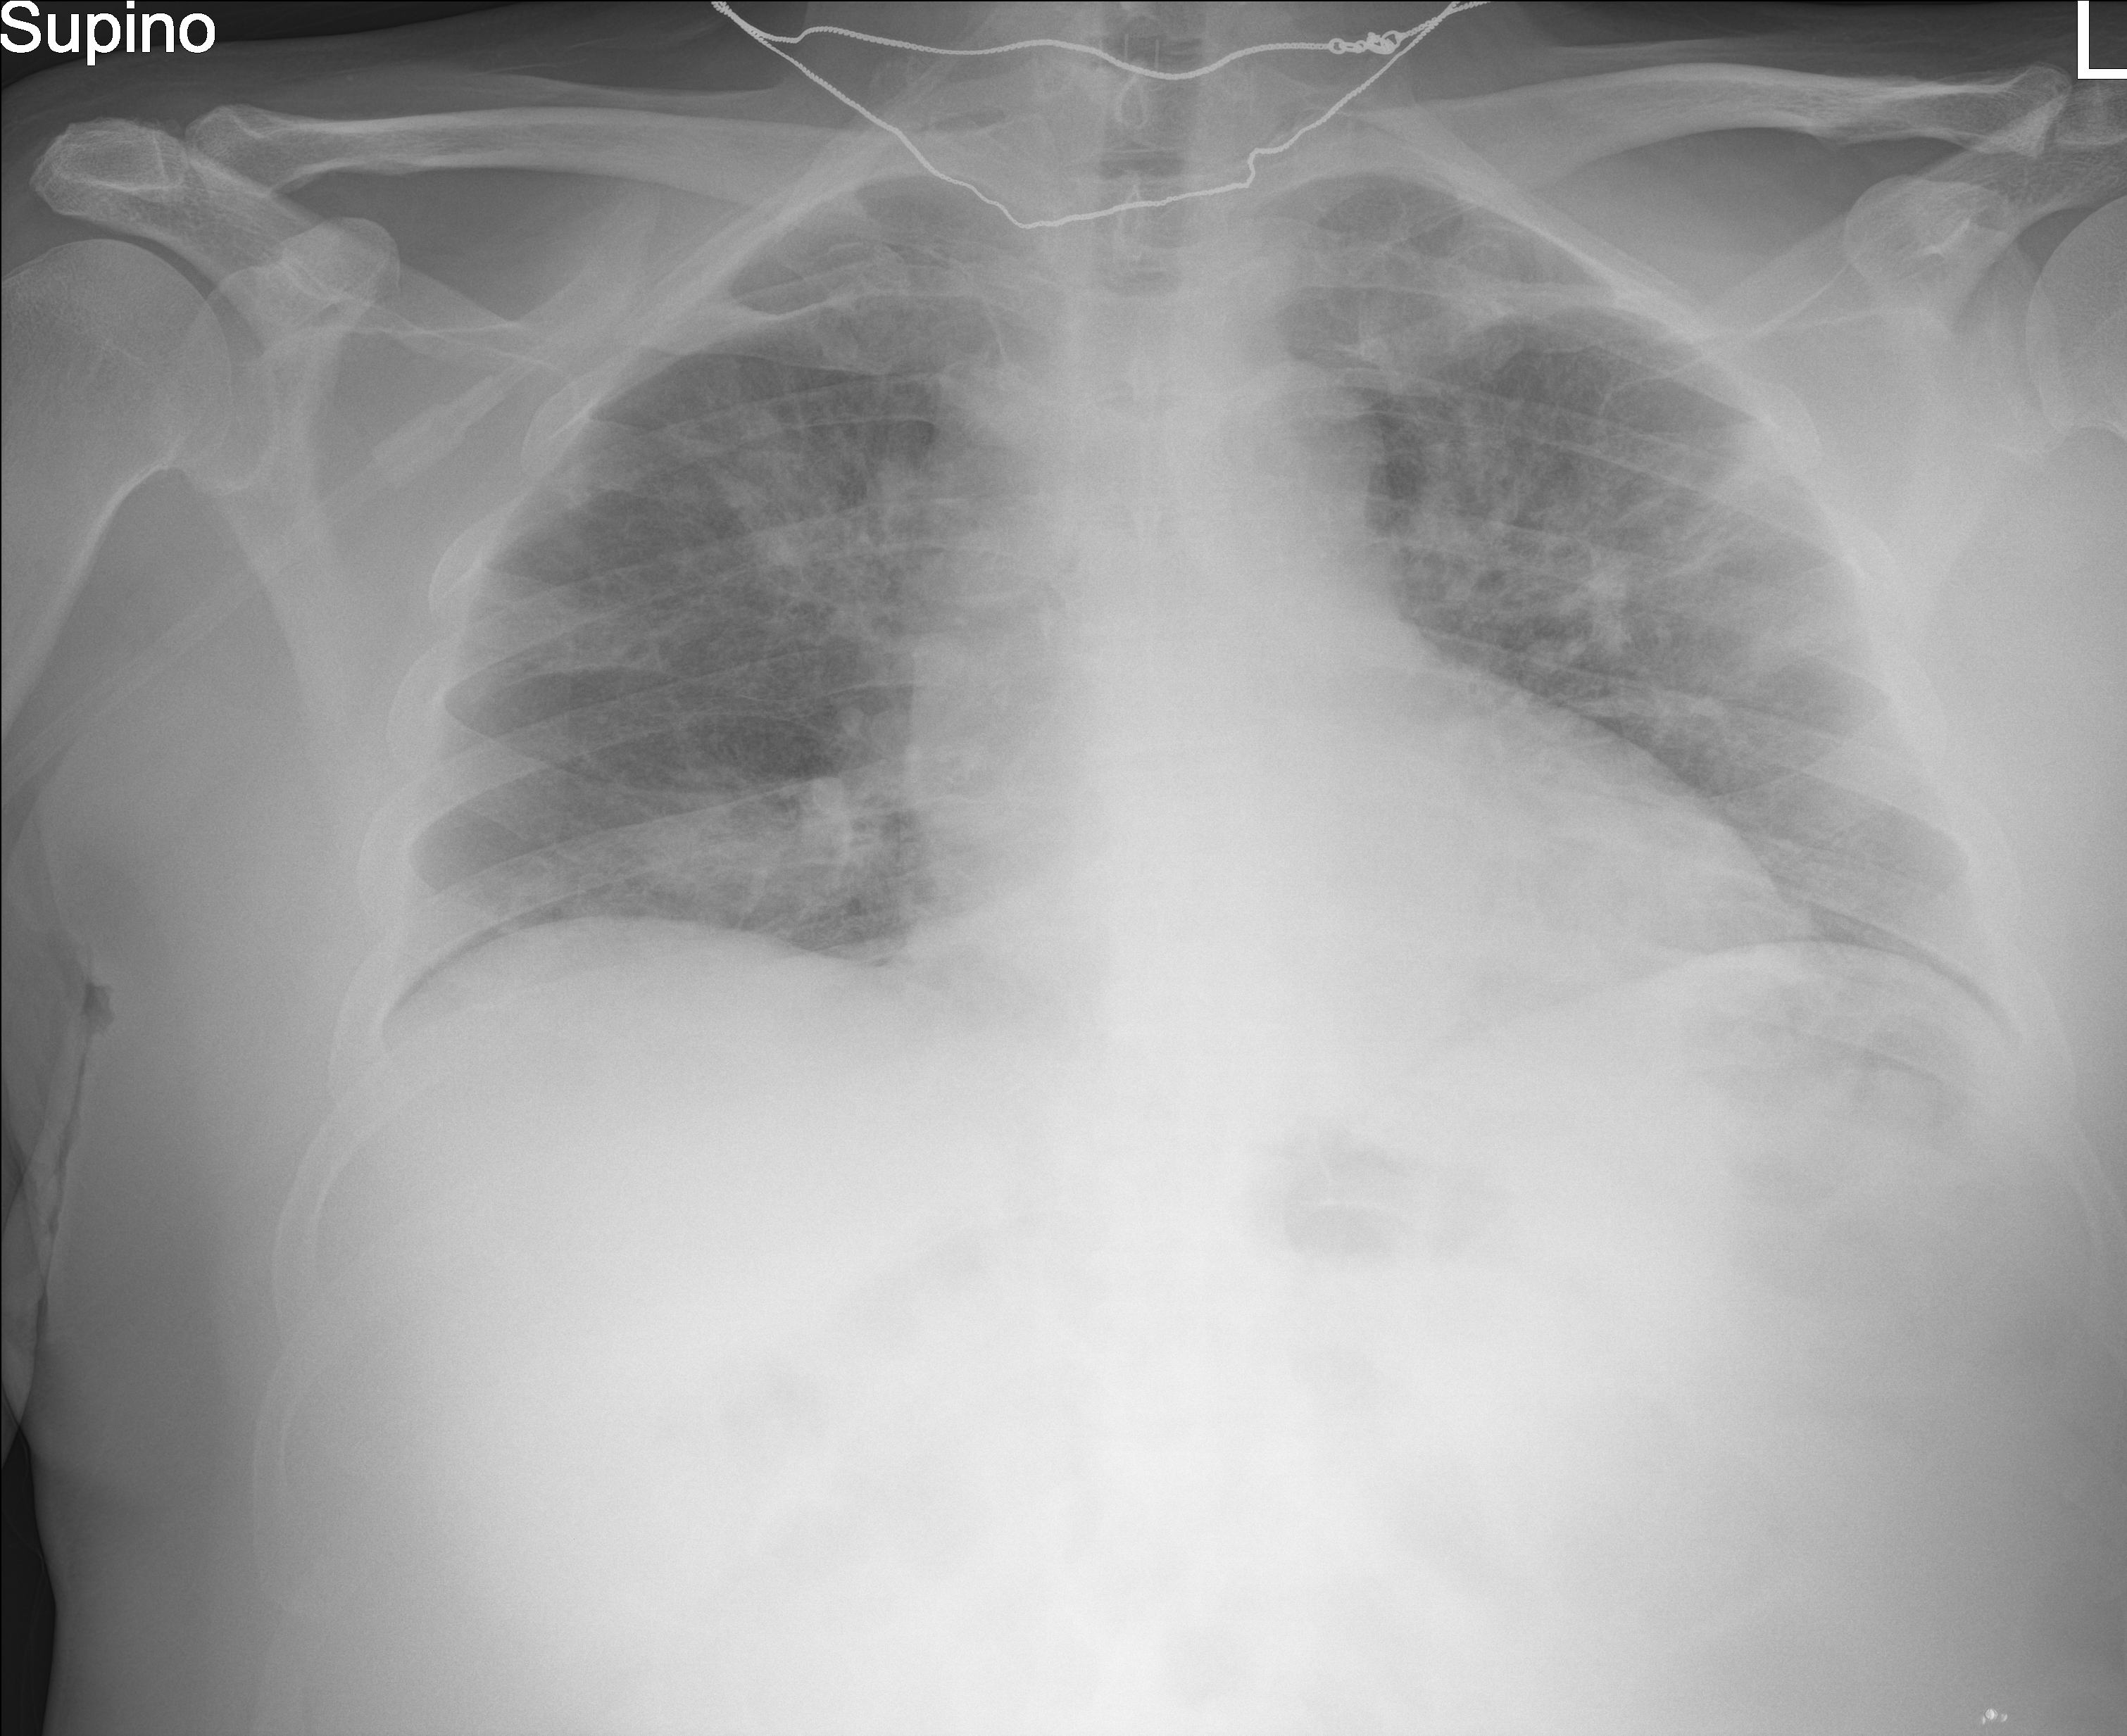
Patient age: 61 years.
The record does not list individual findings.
Examination: CXR
Projection: AP
Sex: male
COVID-19 swab: positive (virus detected)